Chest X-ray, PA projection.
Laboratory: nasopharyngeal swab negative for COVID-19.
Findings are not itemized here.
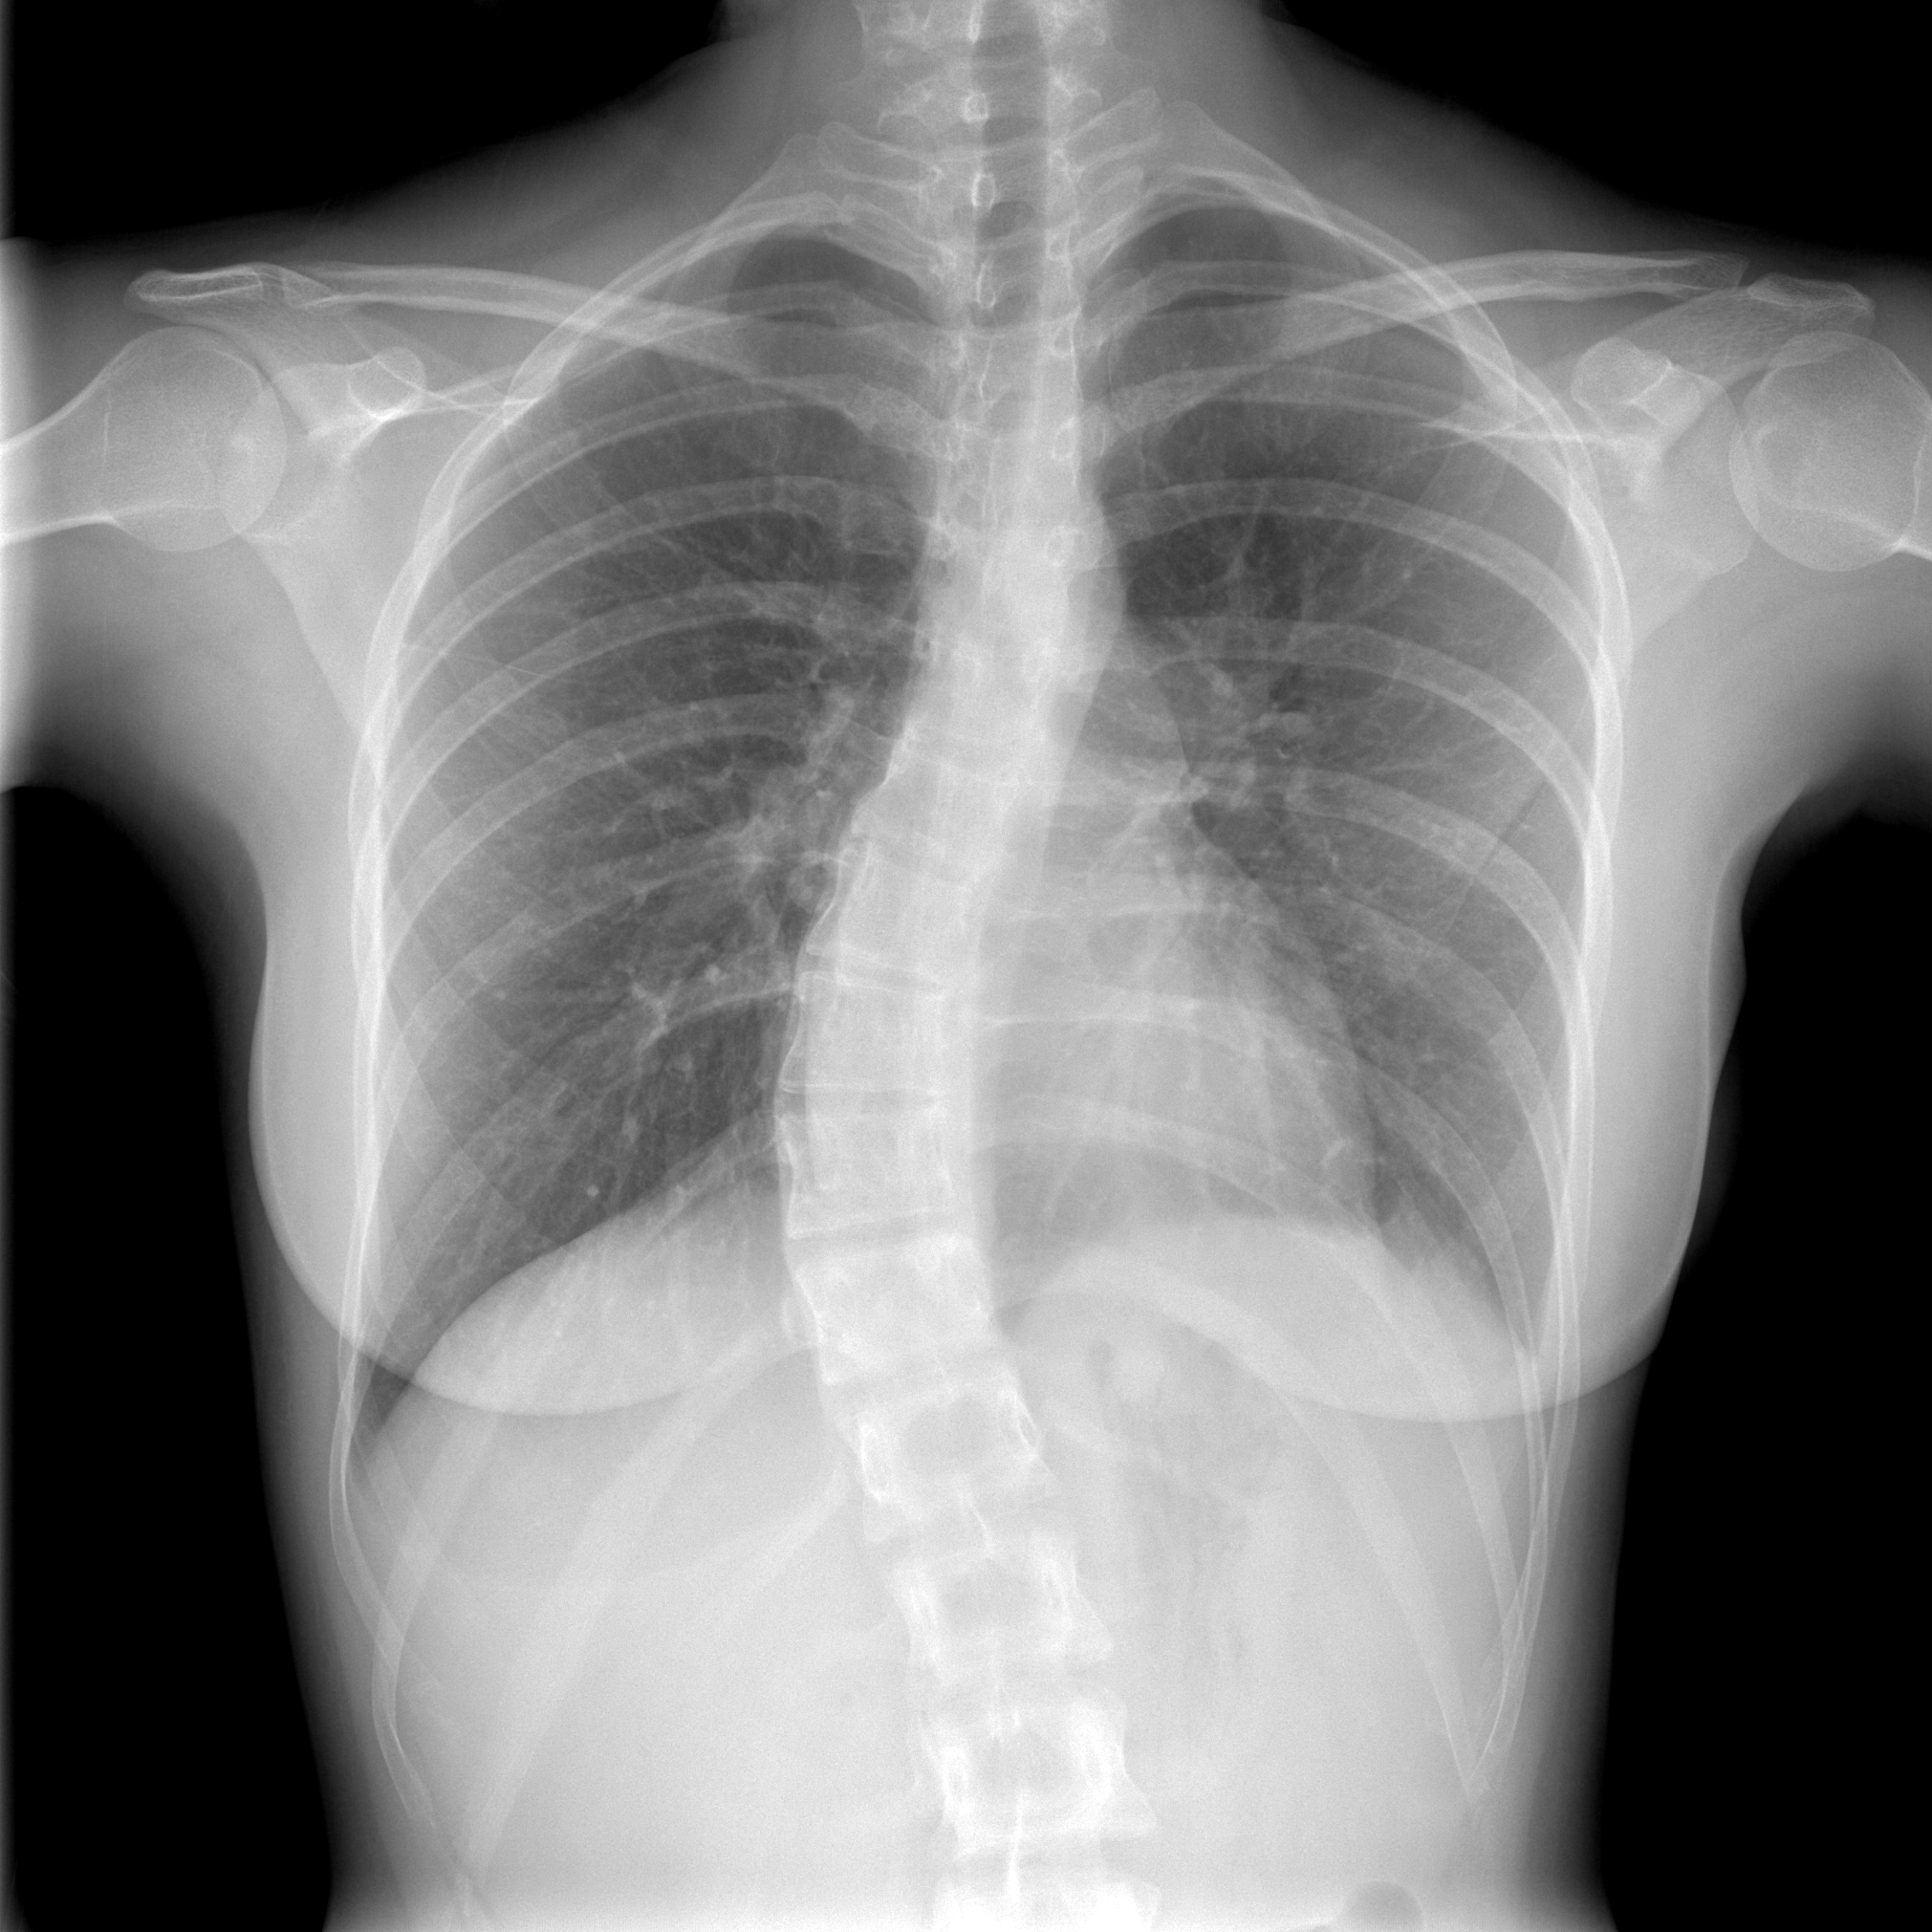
Finding label: no apparent lung finding recorded